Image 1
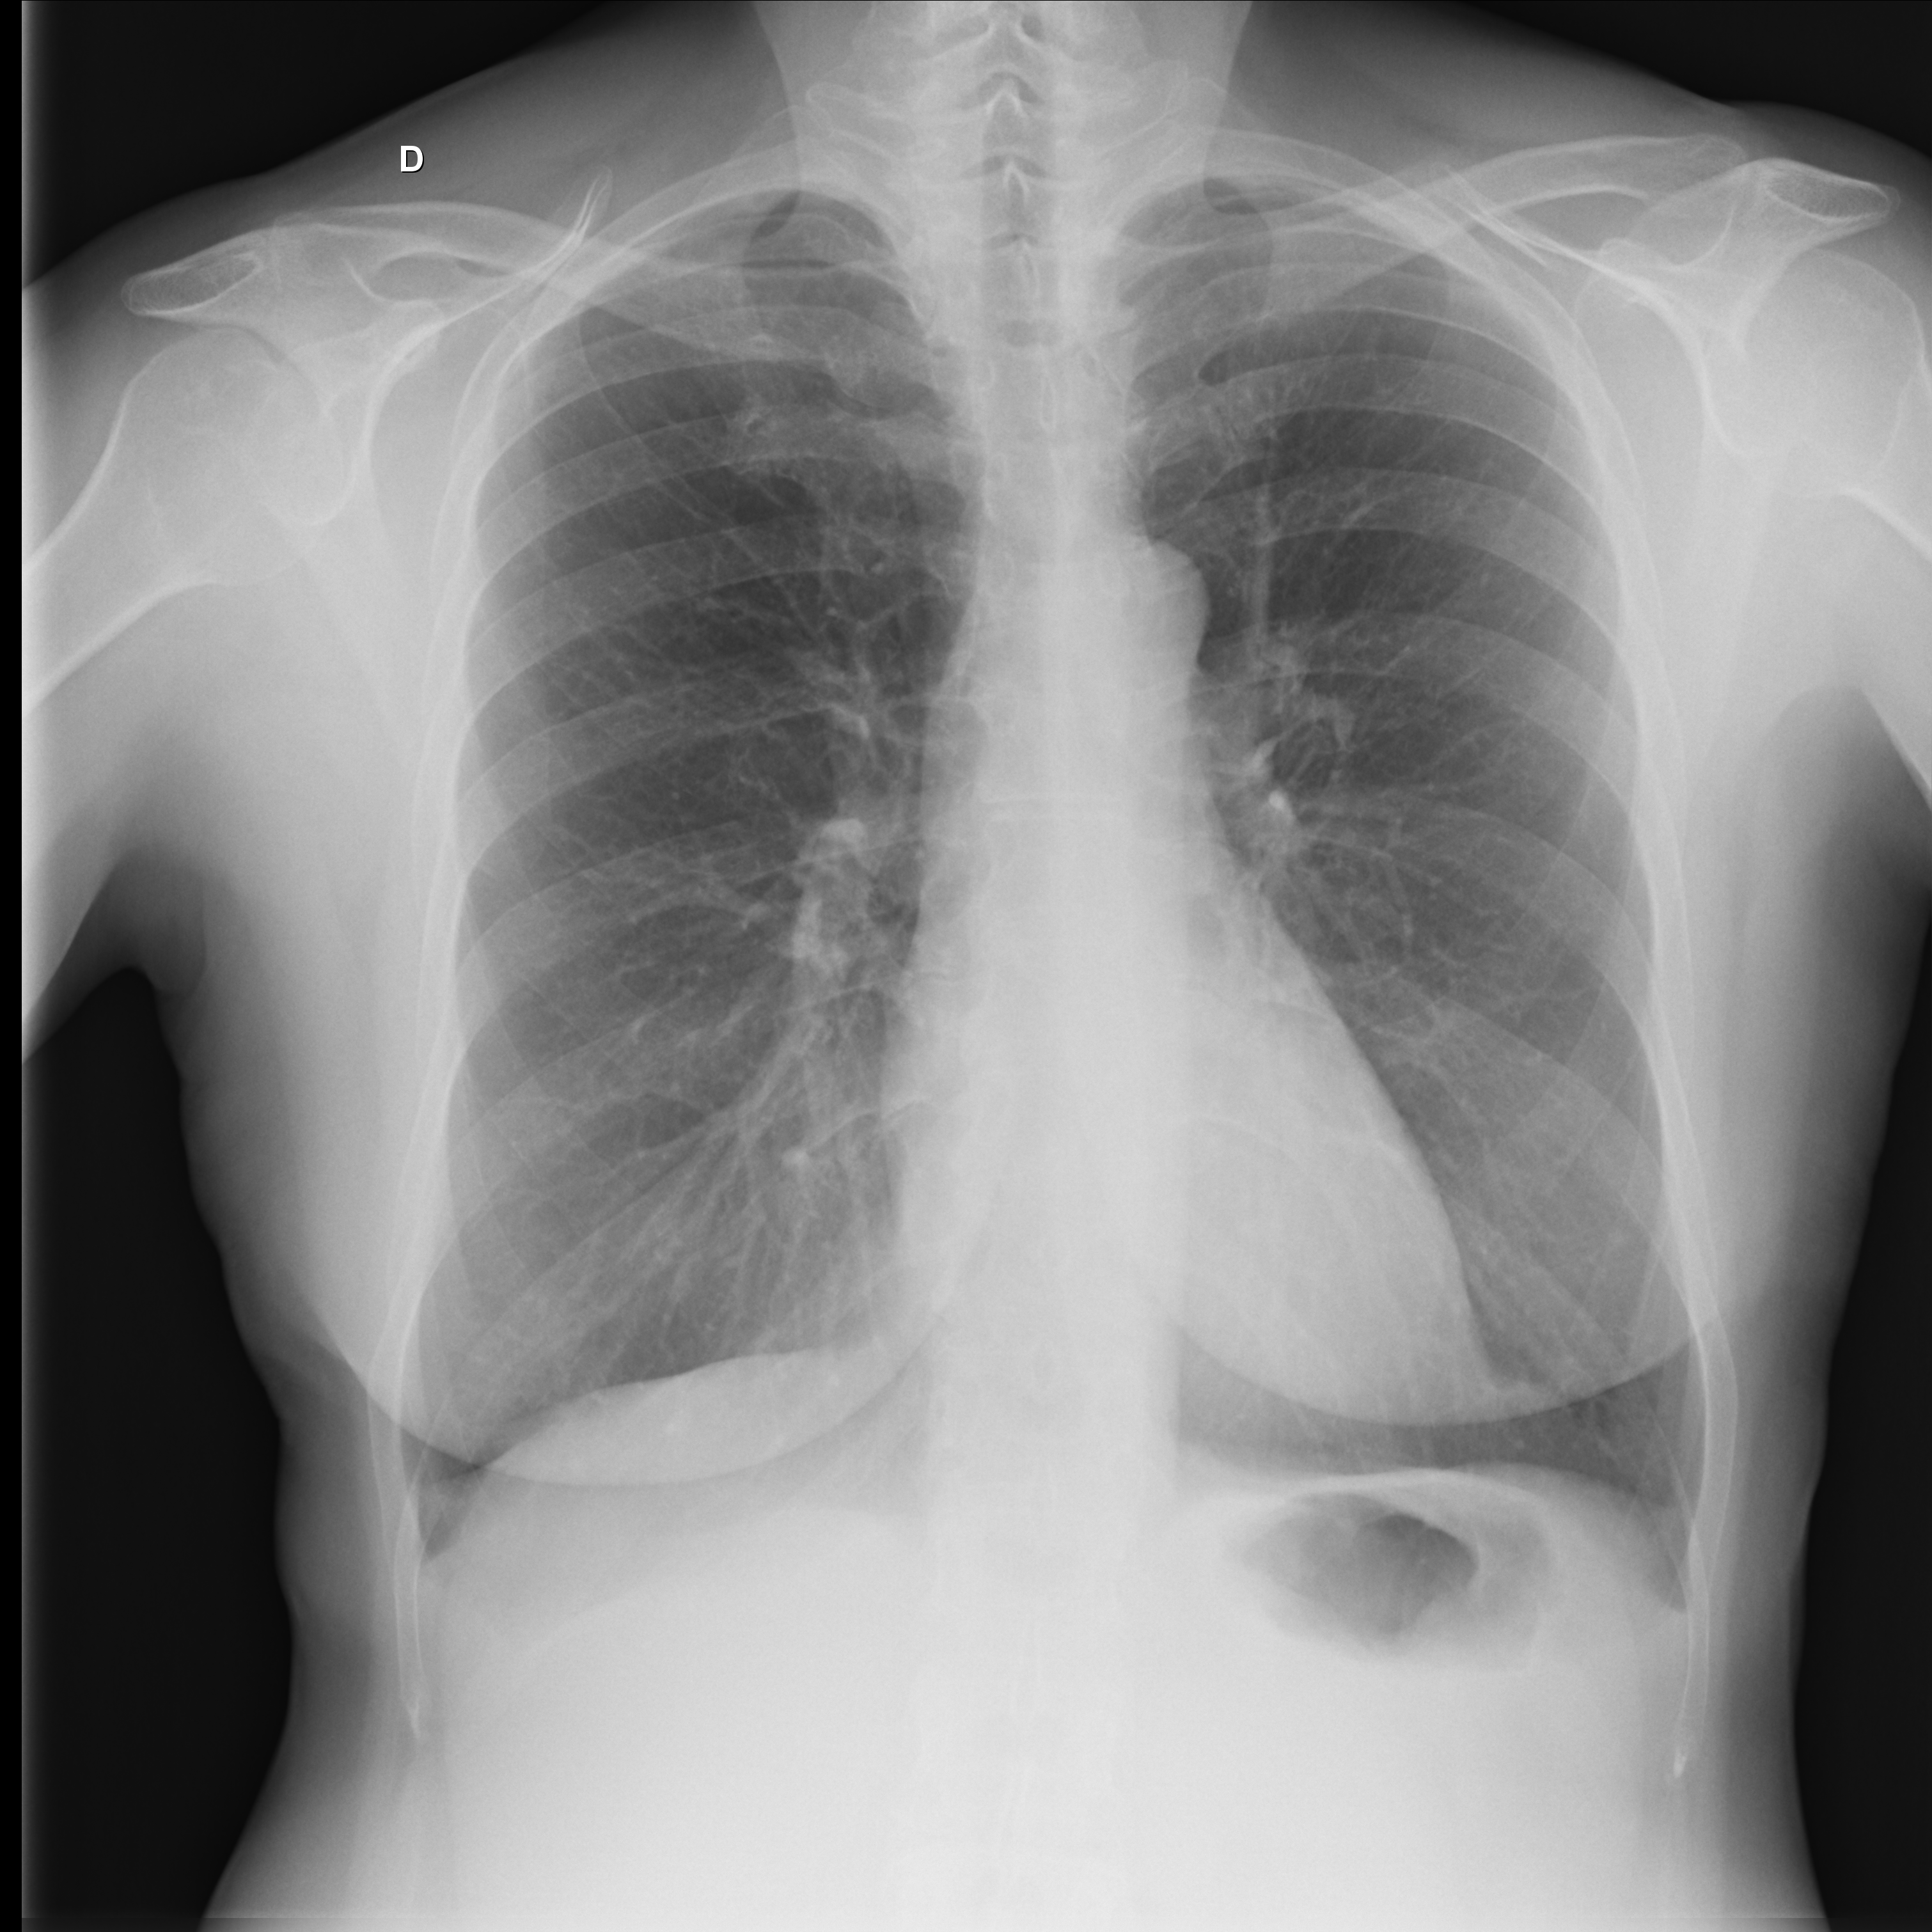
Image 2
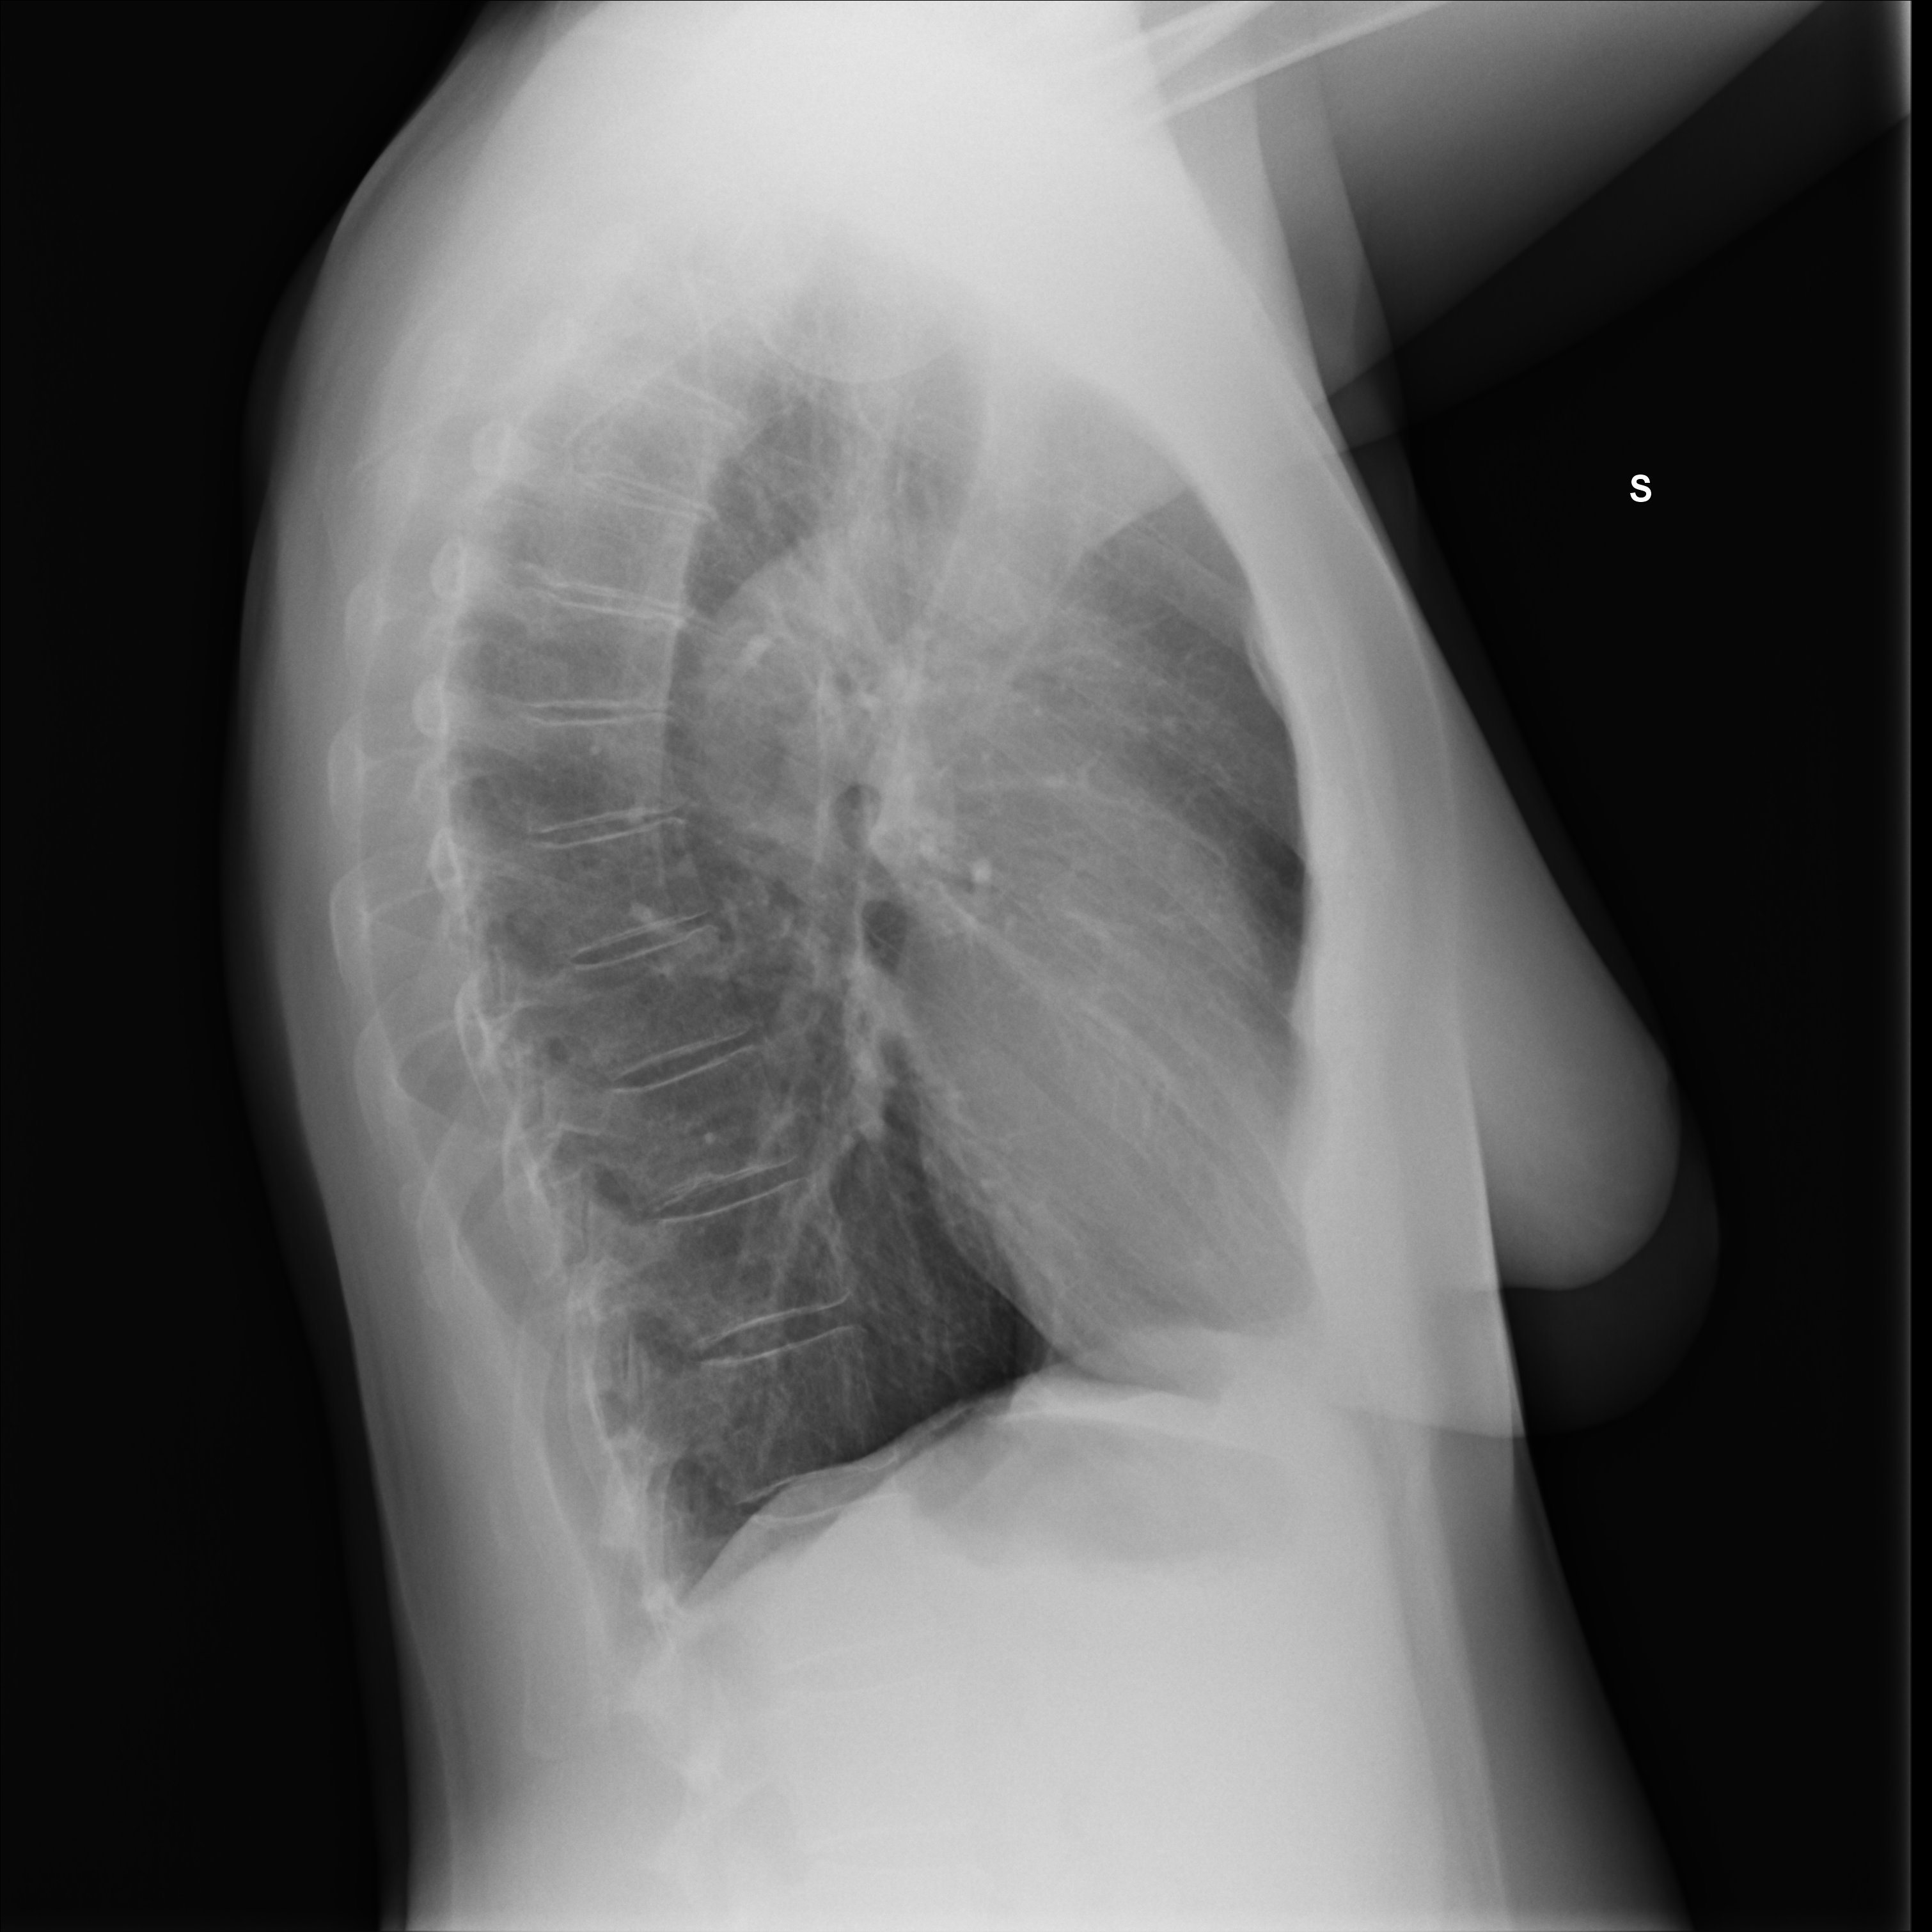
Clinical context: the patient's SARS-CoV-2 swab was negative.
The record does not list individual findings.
Examination: chest X-ray
Projection: PA (Image 1), lateral (Image 2)
Recorded assessment: no apparent lung pathology